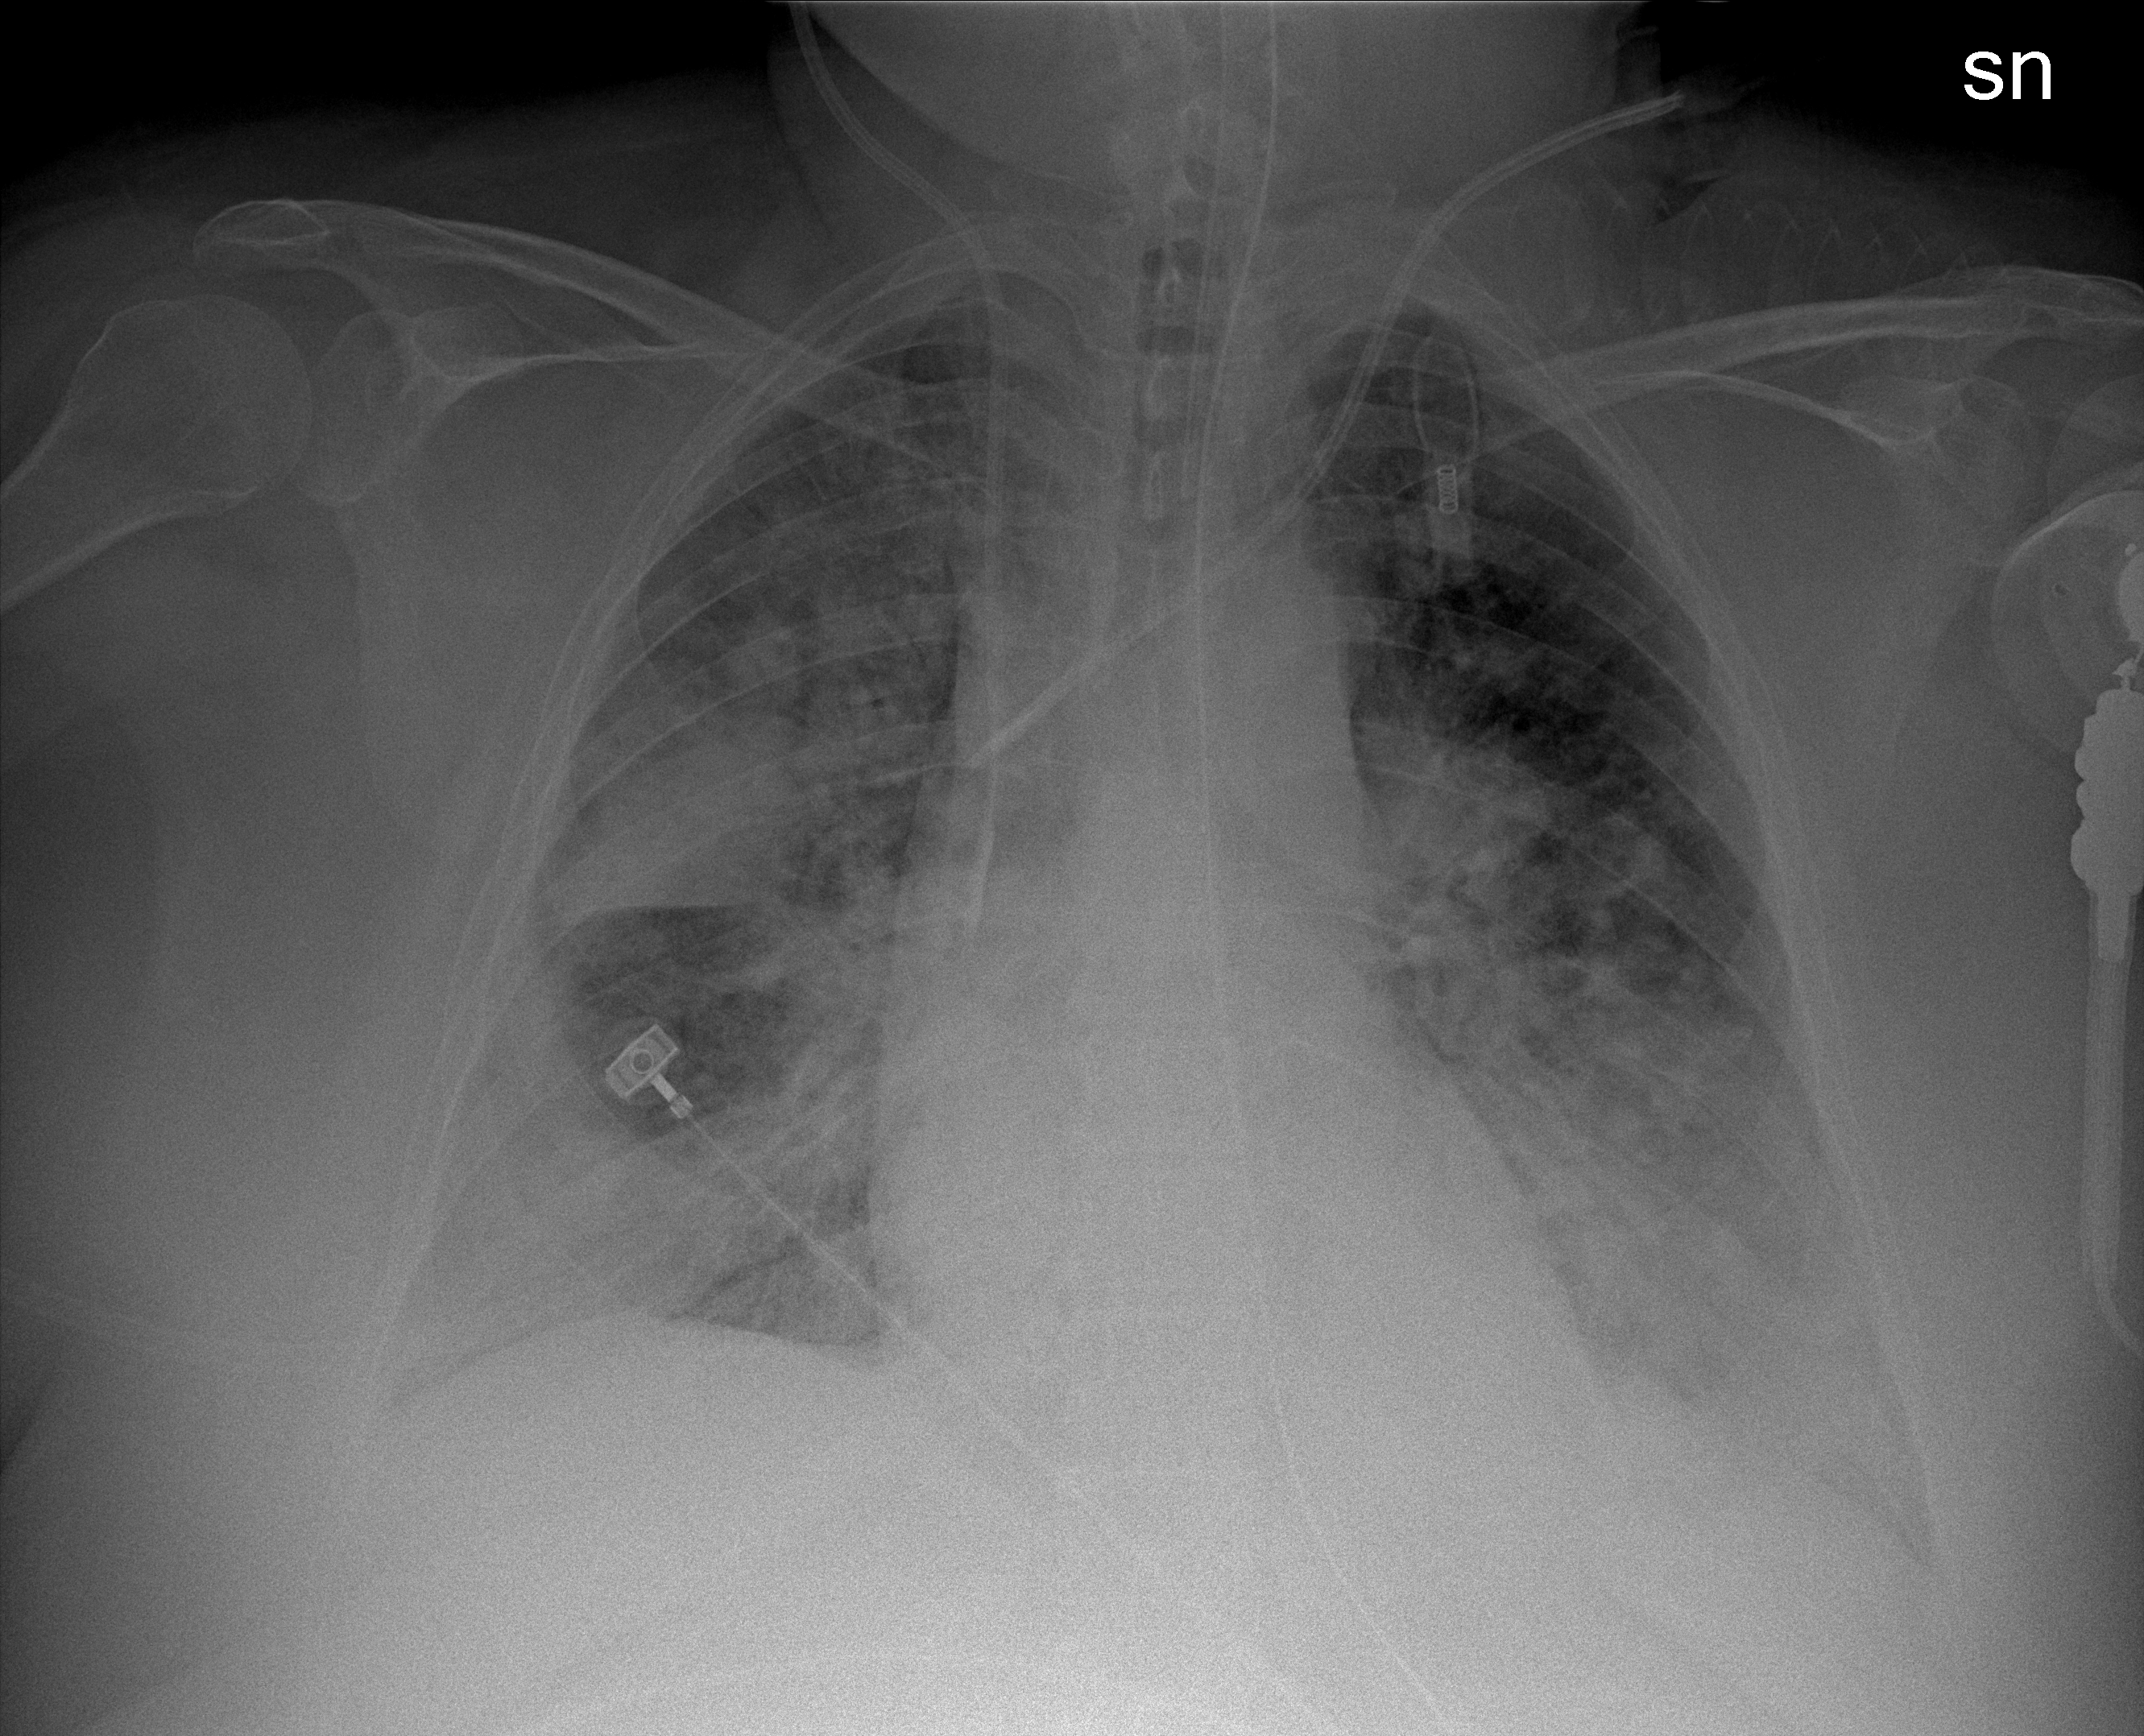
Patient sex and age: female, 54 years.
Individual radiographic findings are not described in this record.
Chest X-ray, AP (anteroposterior) projection.
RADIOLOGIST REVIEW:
Abnormal finding present.
LABORATORY (SARS-CoV-2, nasopharyngeal swab):
Positive (virus detected).